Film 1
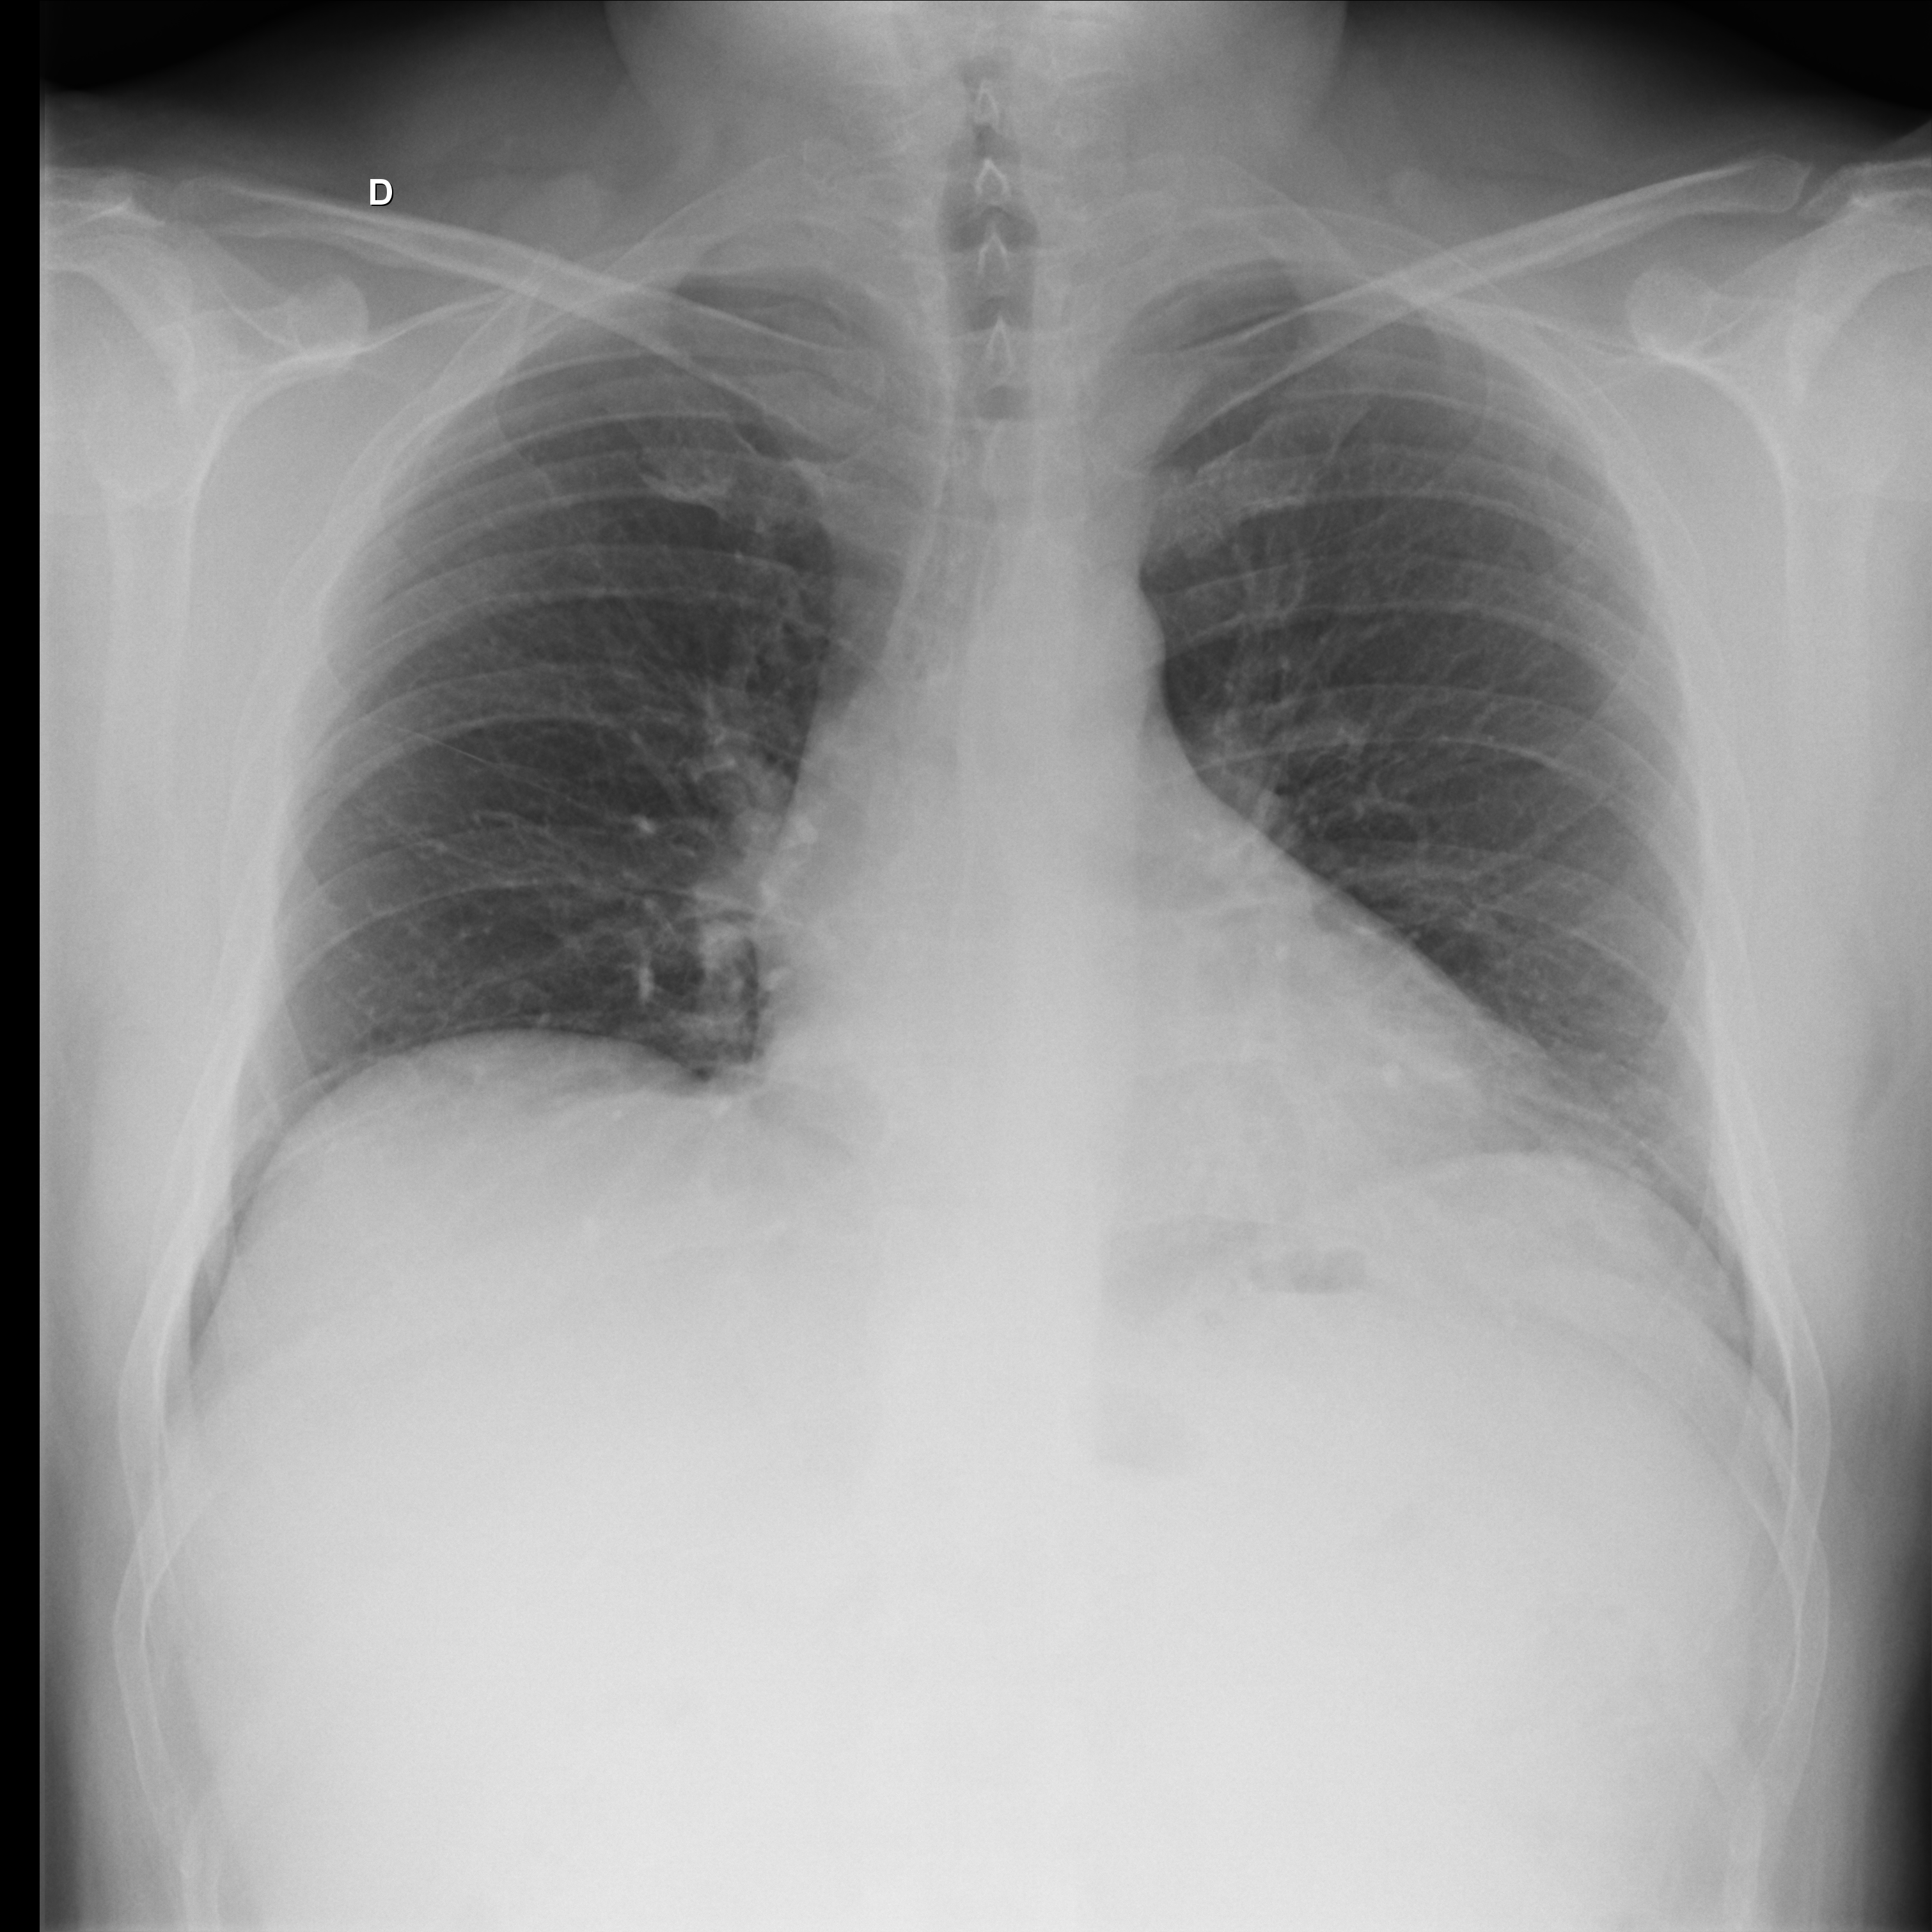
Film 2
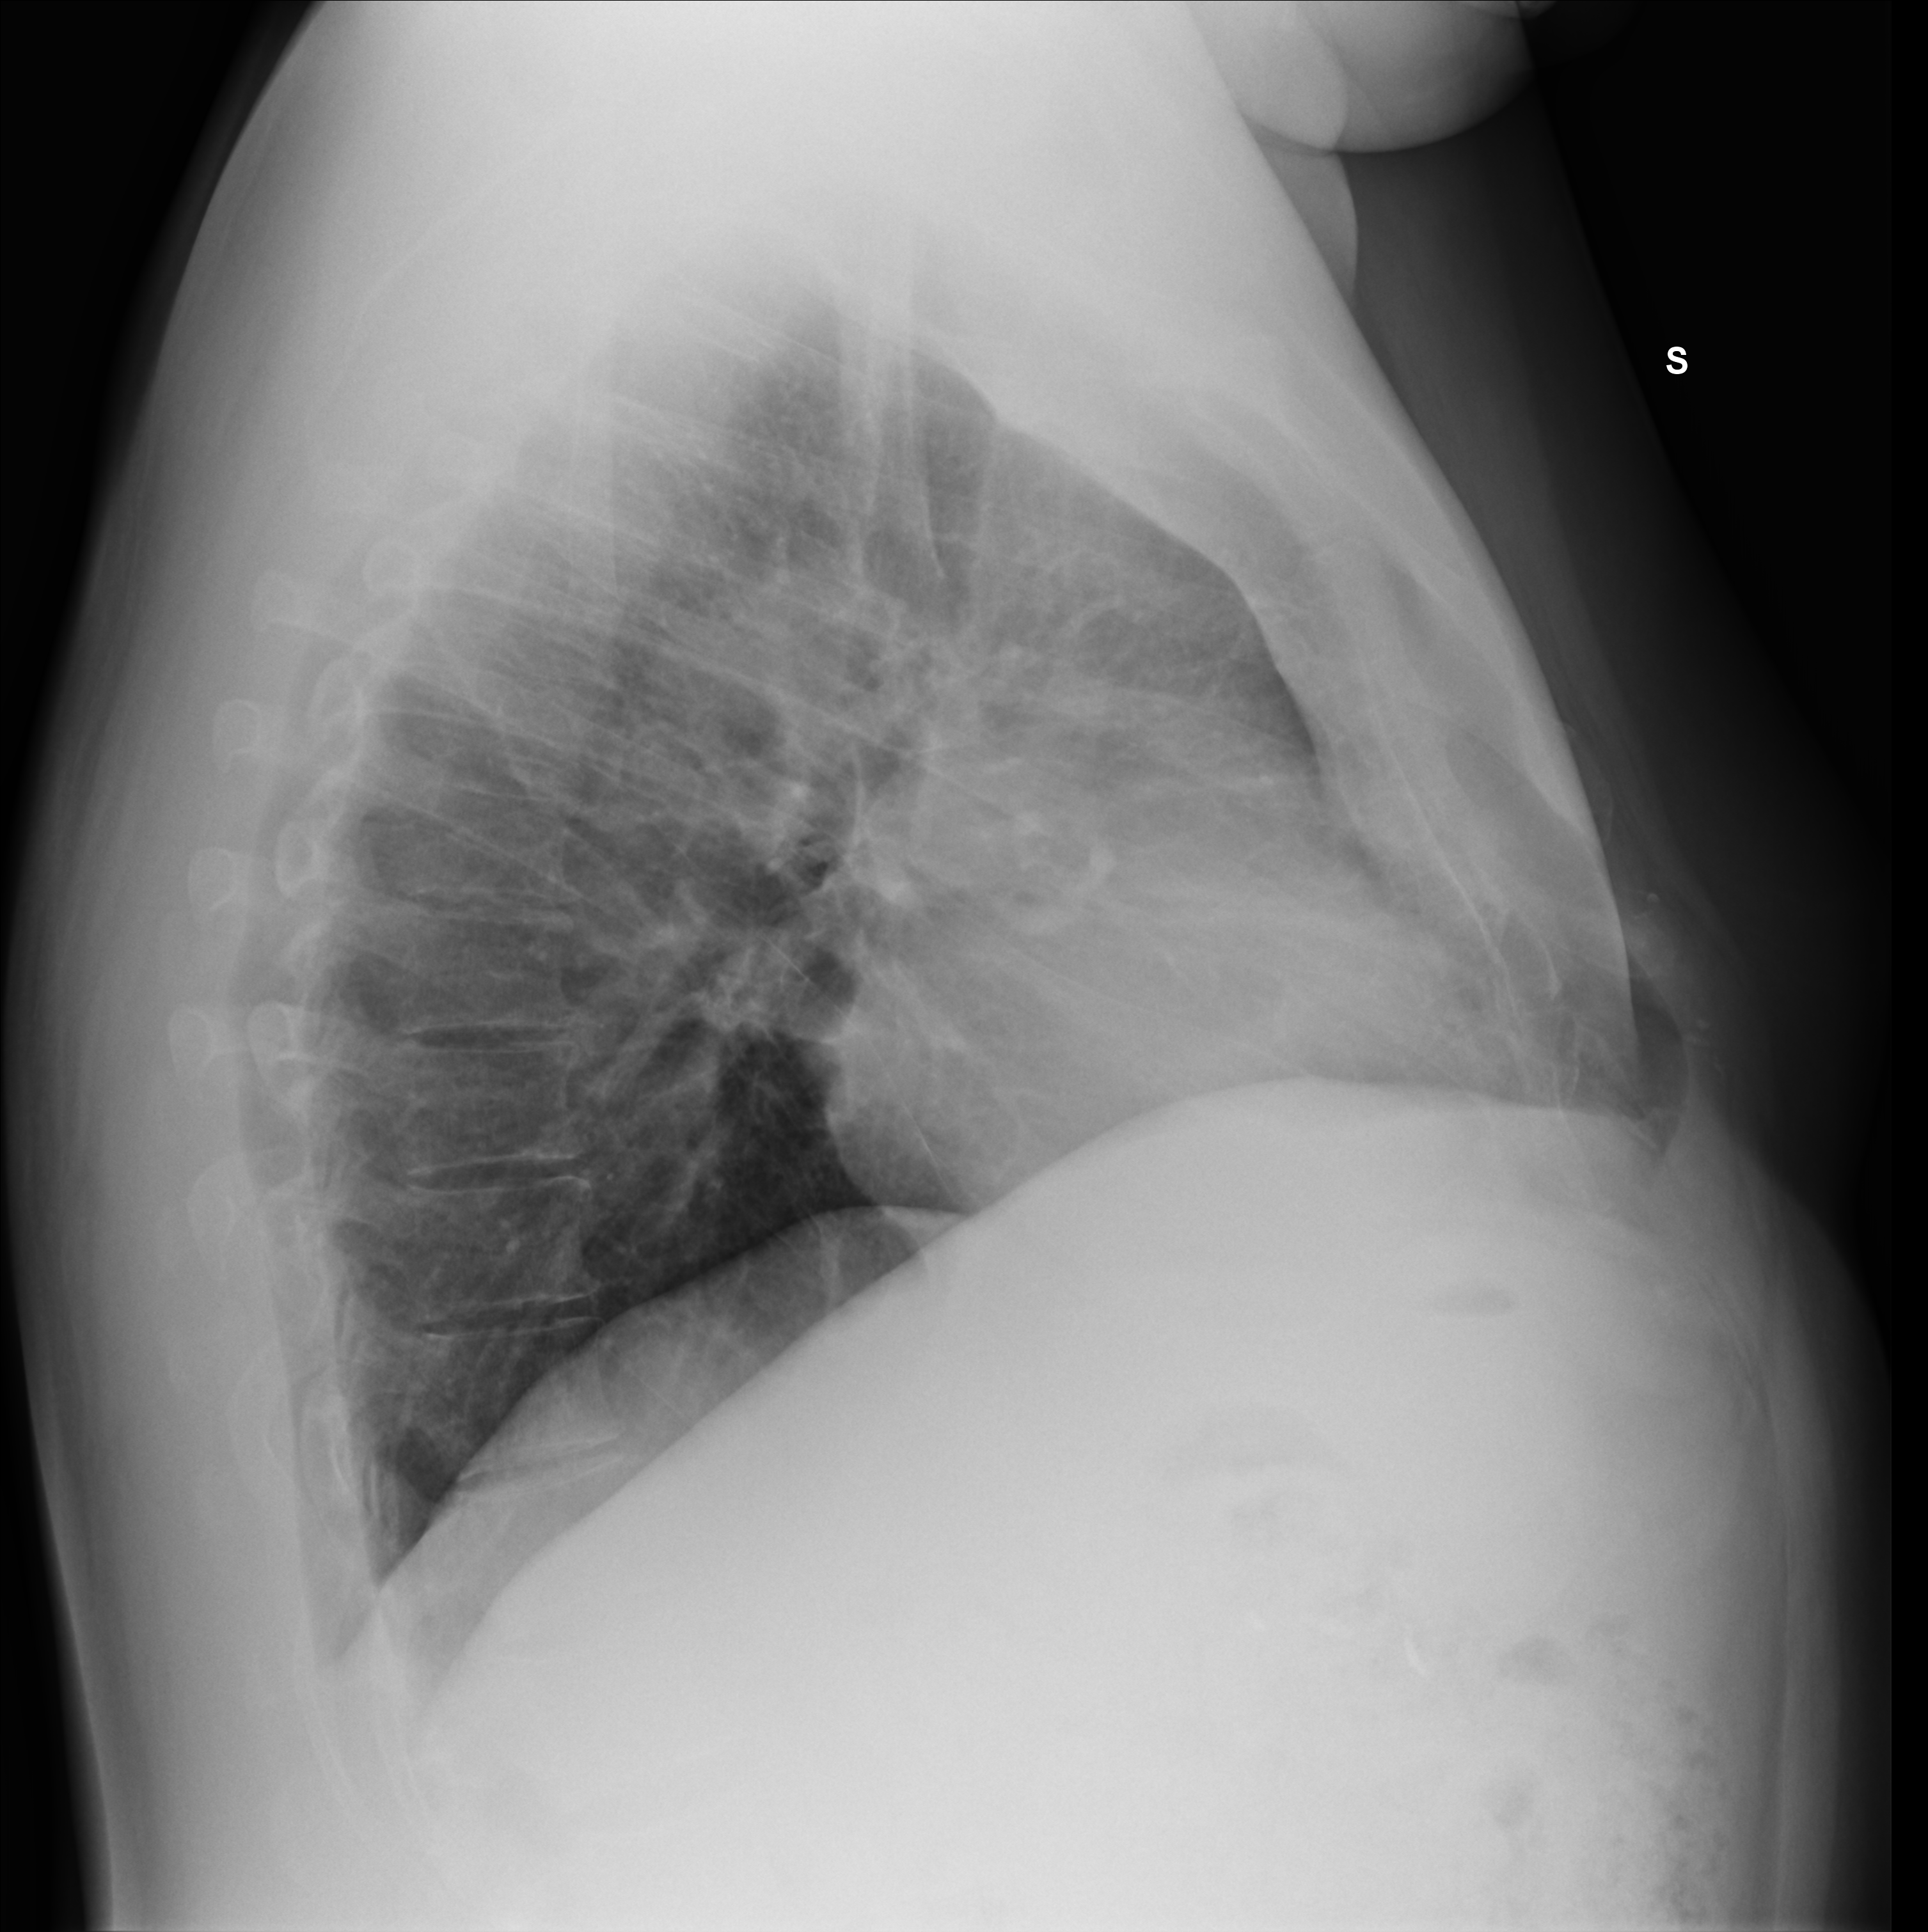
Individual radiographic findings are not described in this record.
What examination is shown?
Chest radiographs from one examination: PA (Film 1), lateral (Film 2).
Laboratory testing of a nasopharyngeal swab was negative for SARS-CoV-2.
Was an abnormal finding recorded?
No. According to the record, there is no apparent lung pathology.